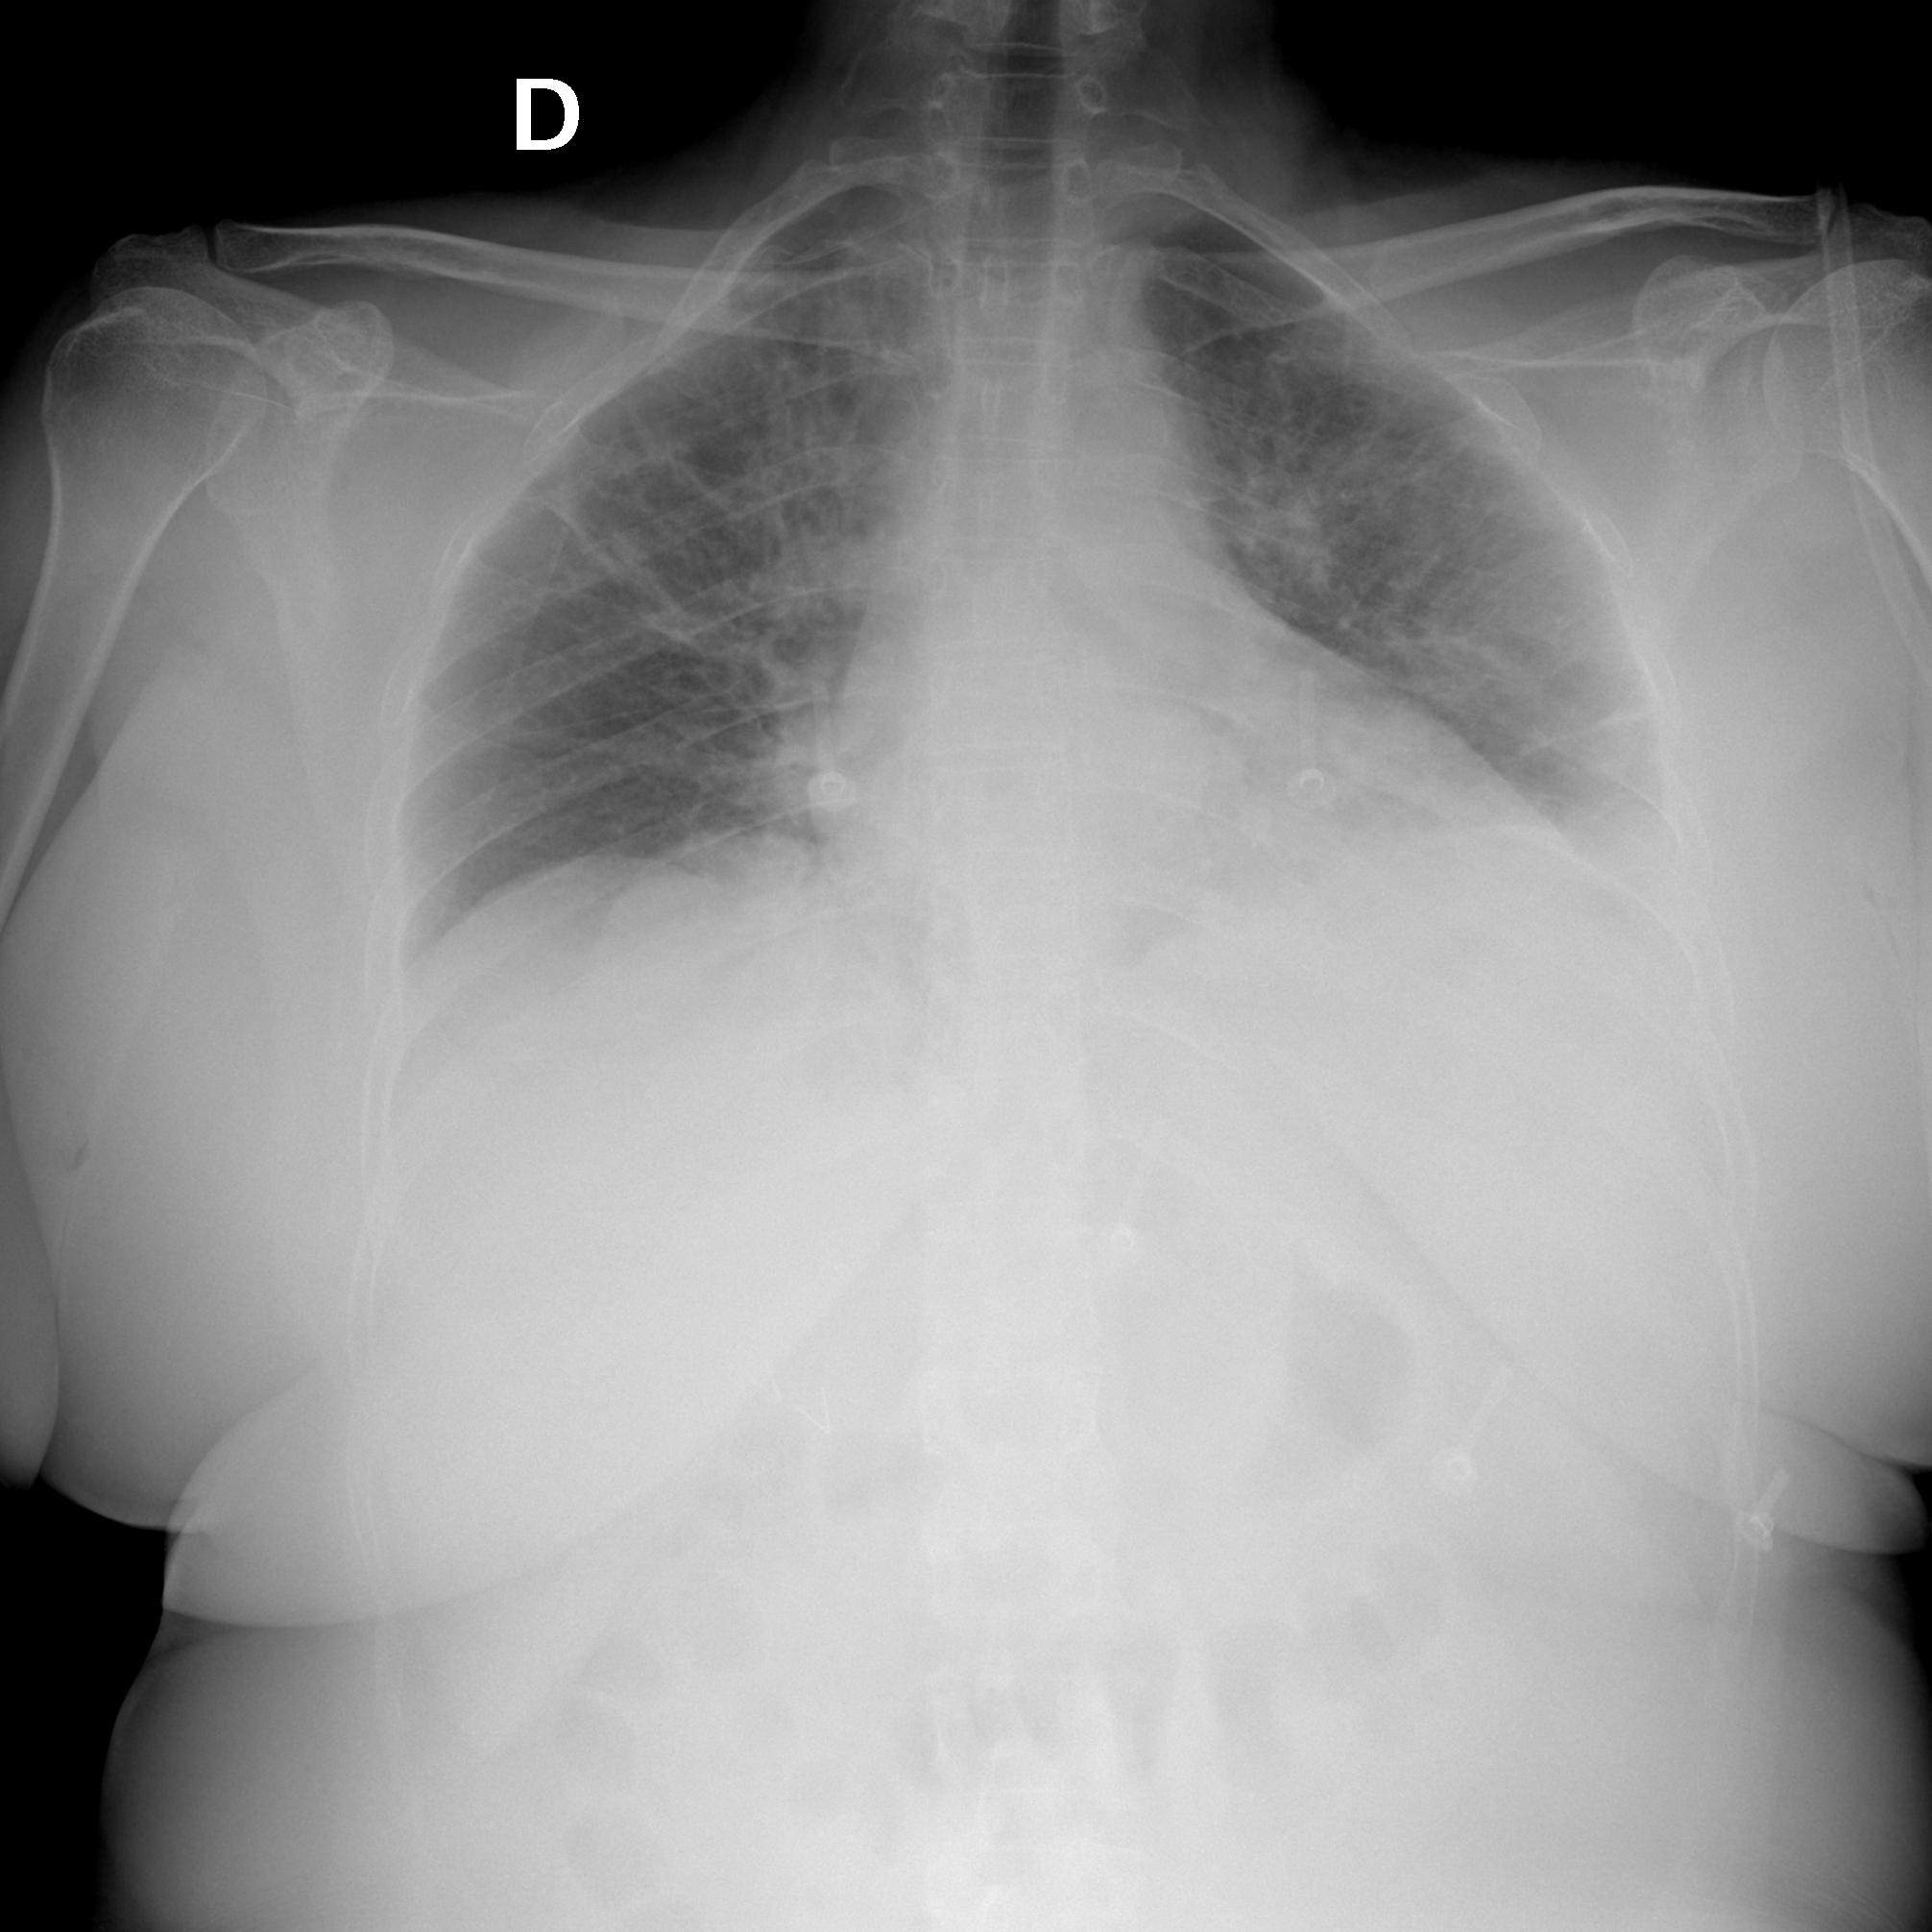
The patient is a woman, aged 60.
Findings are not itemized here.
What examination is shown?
Chest radiograph, AP view.
The patient tested positive for COVID-19 on a nasopharyngeal swab.